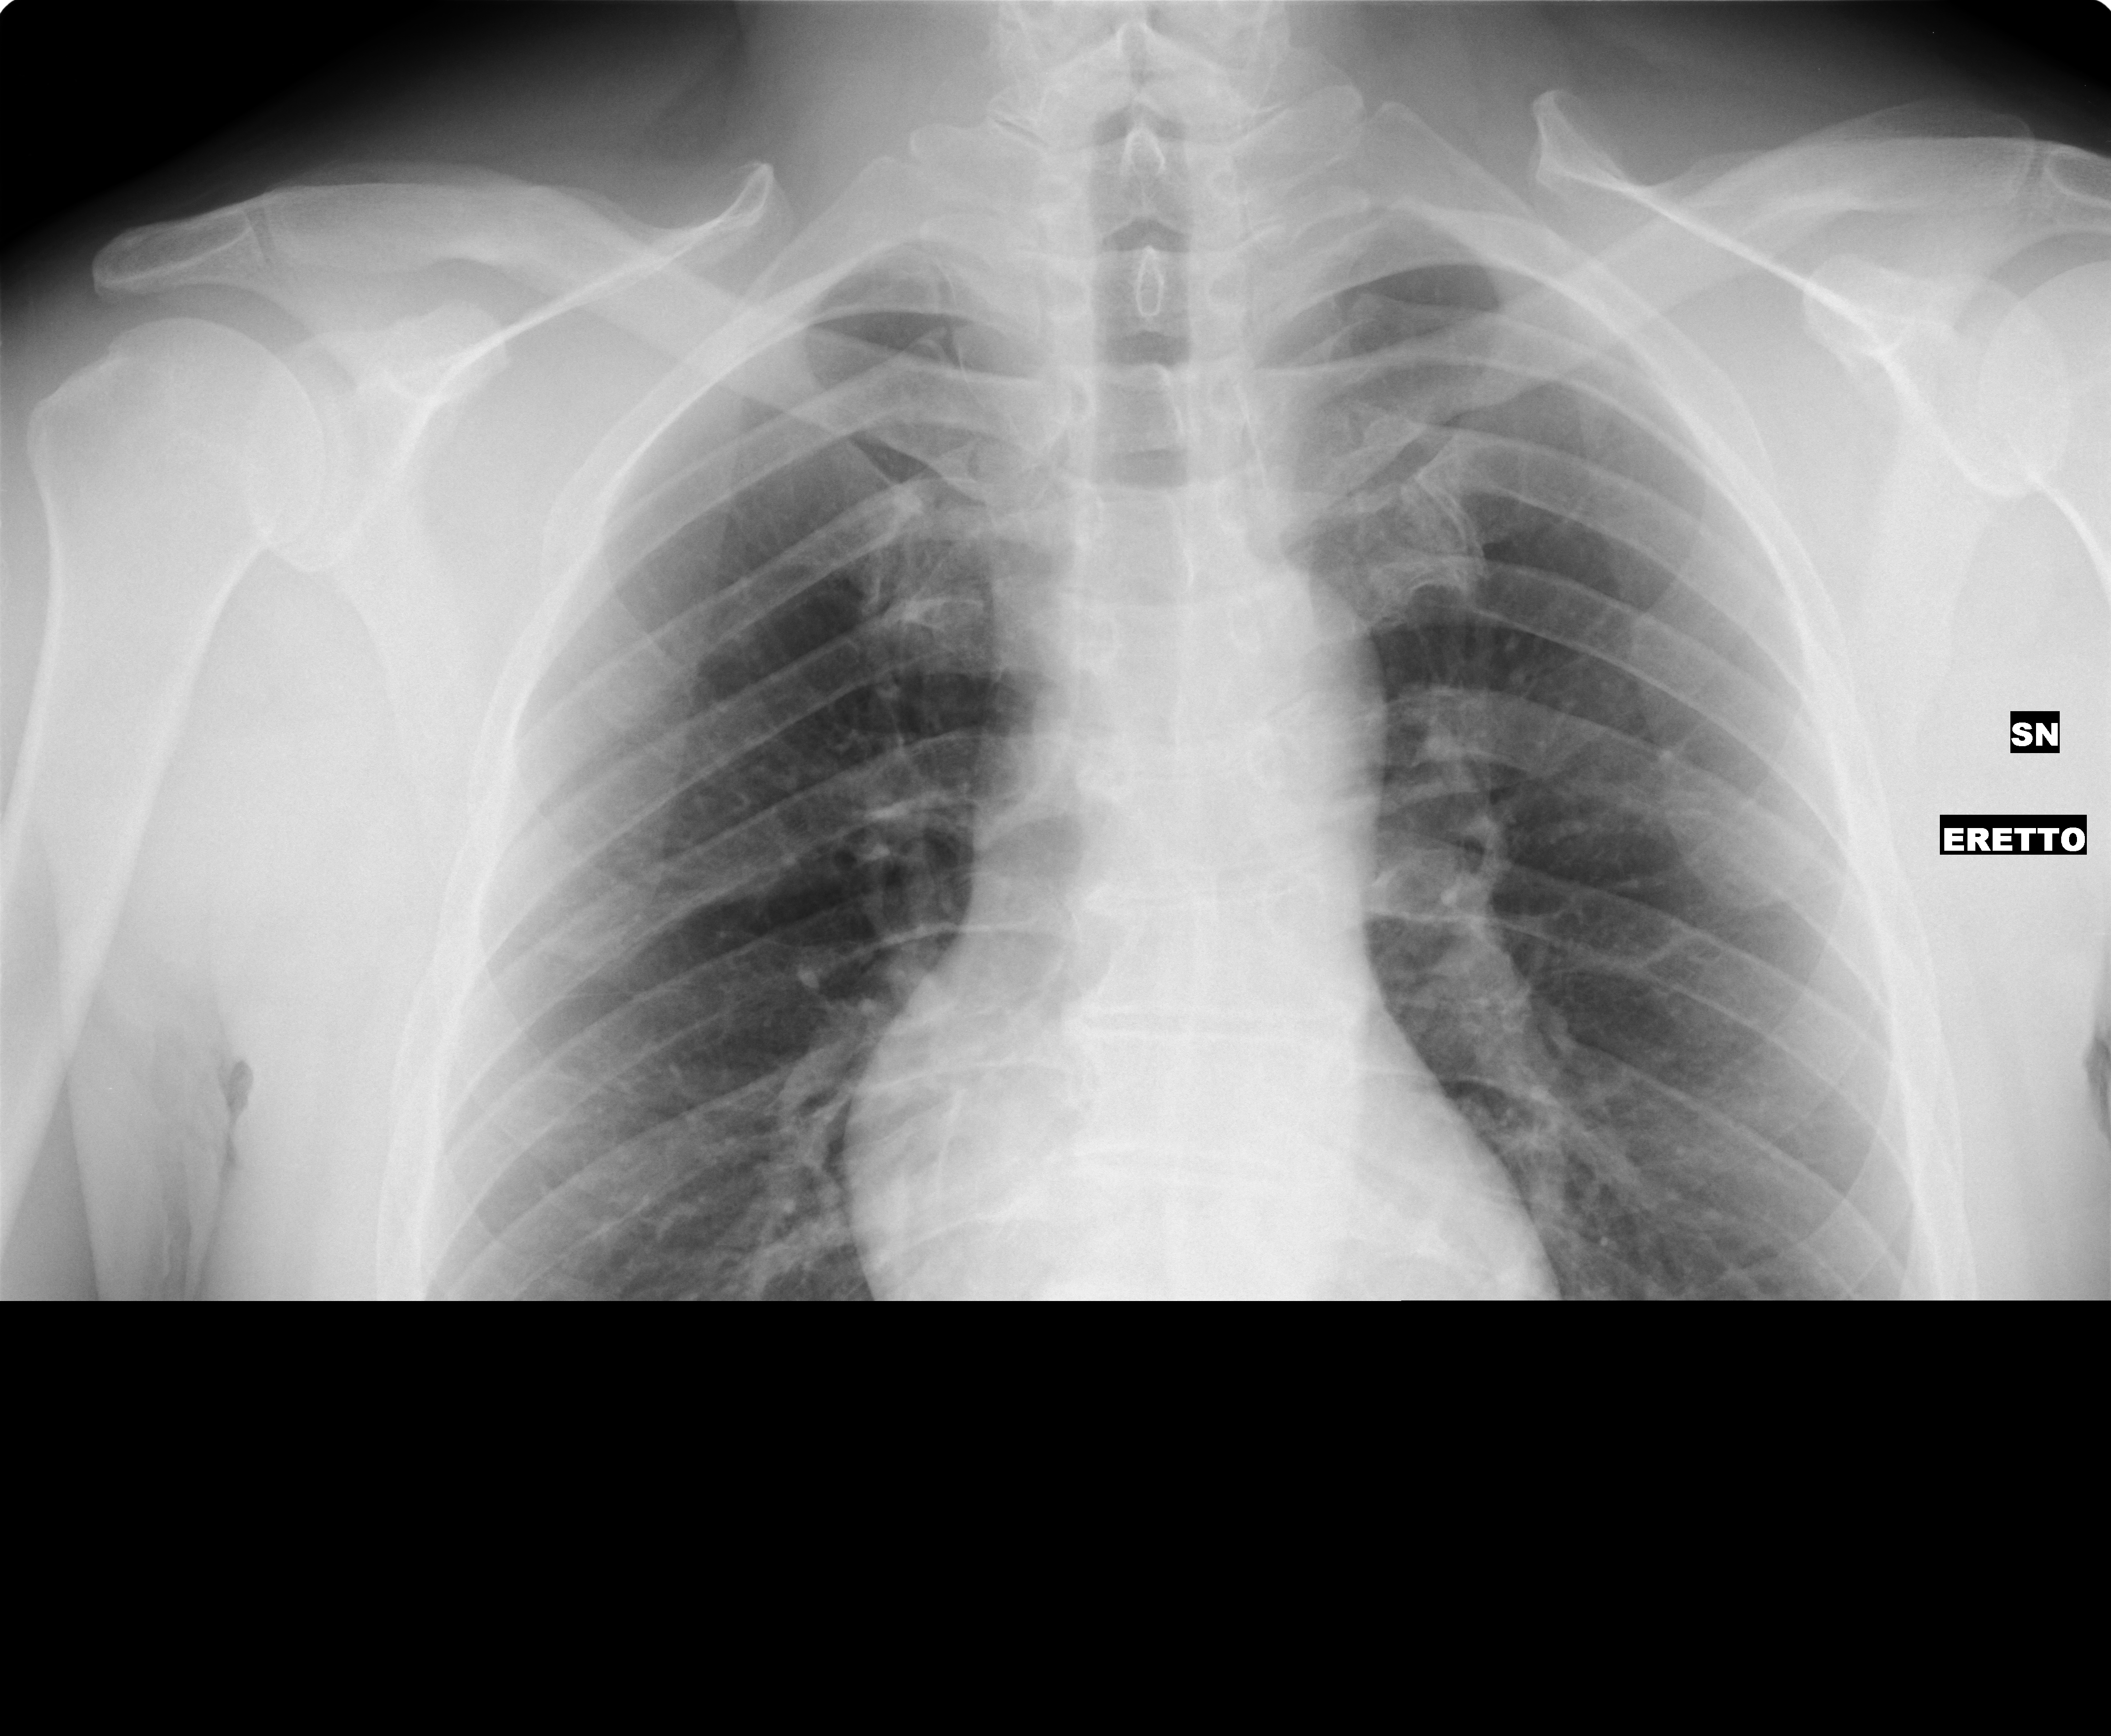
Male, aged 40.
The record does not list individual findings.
Radiograph of the thorax.
The examination was labelled abnormal by radiologists.
The nasopharyngeal swab was positive for SARS-CoV-2.